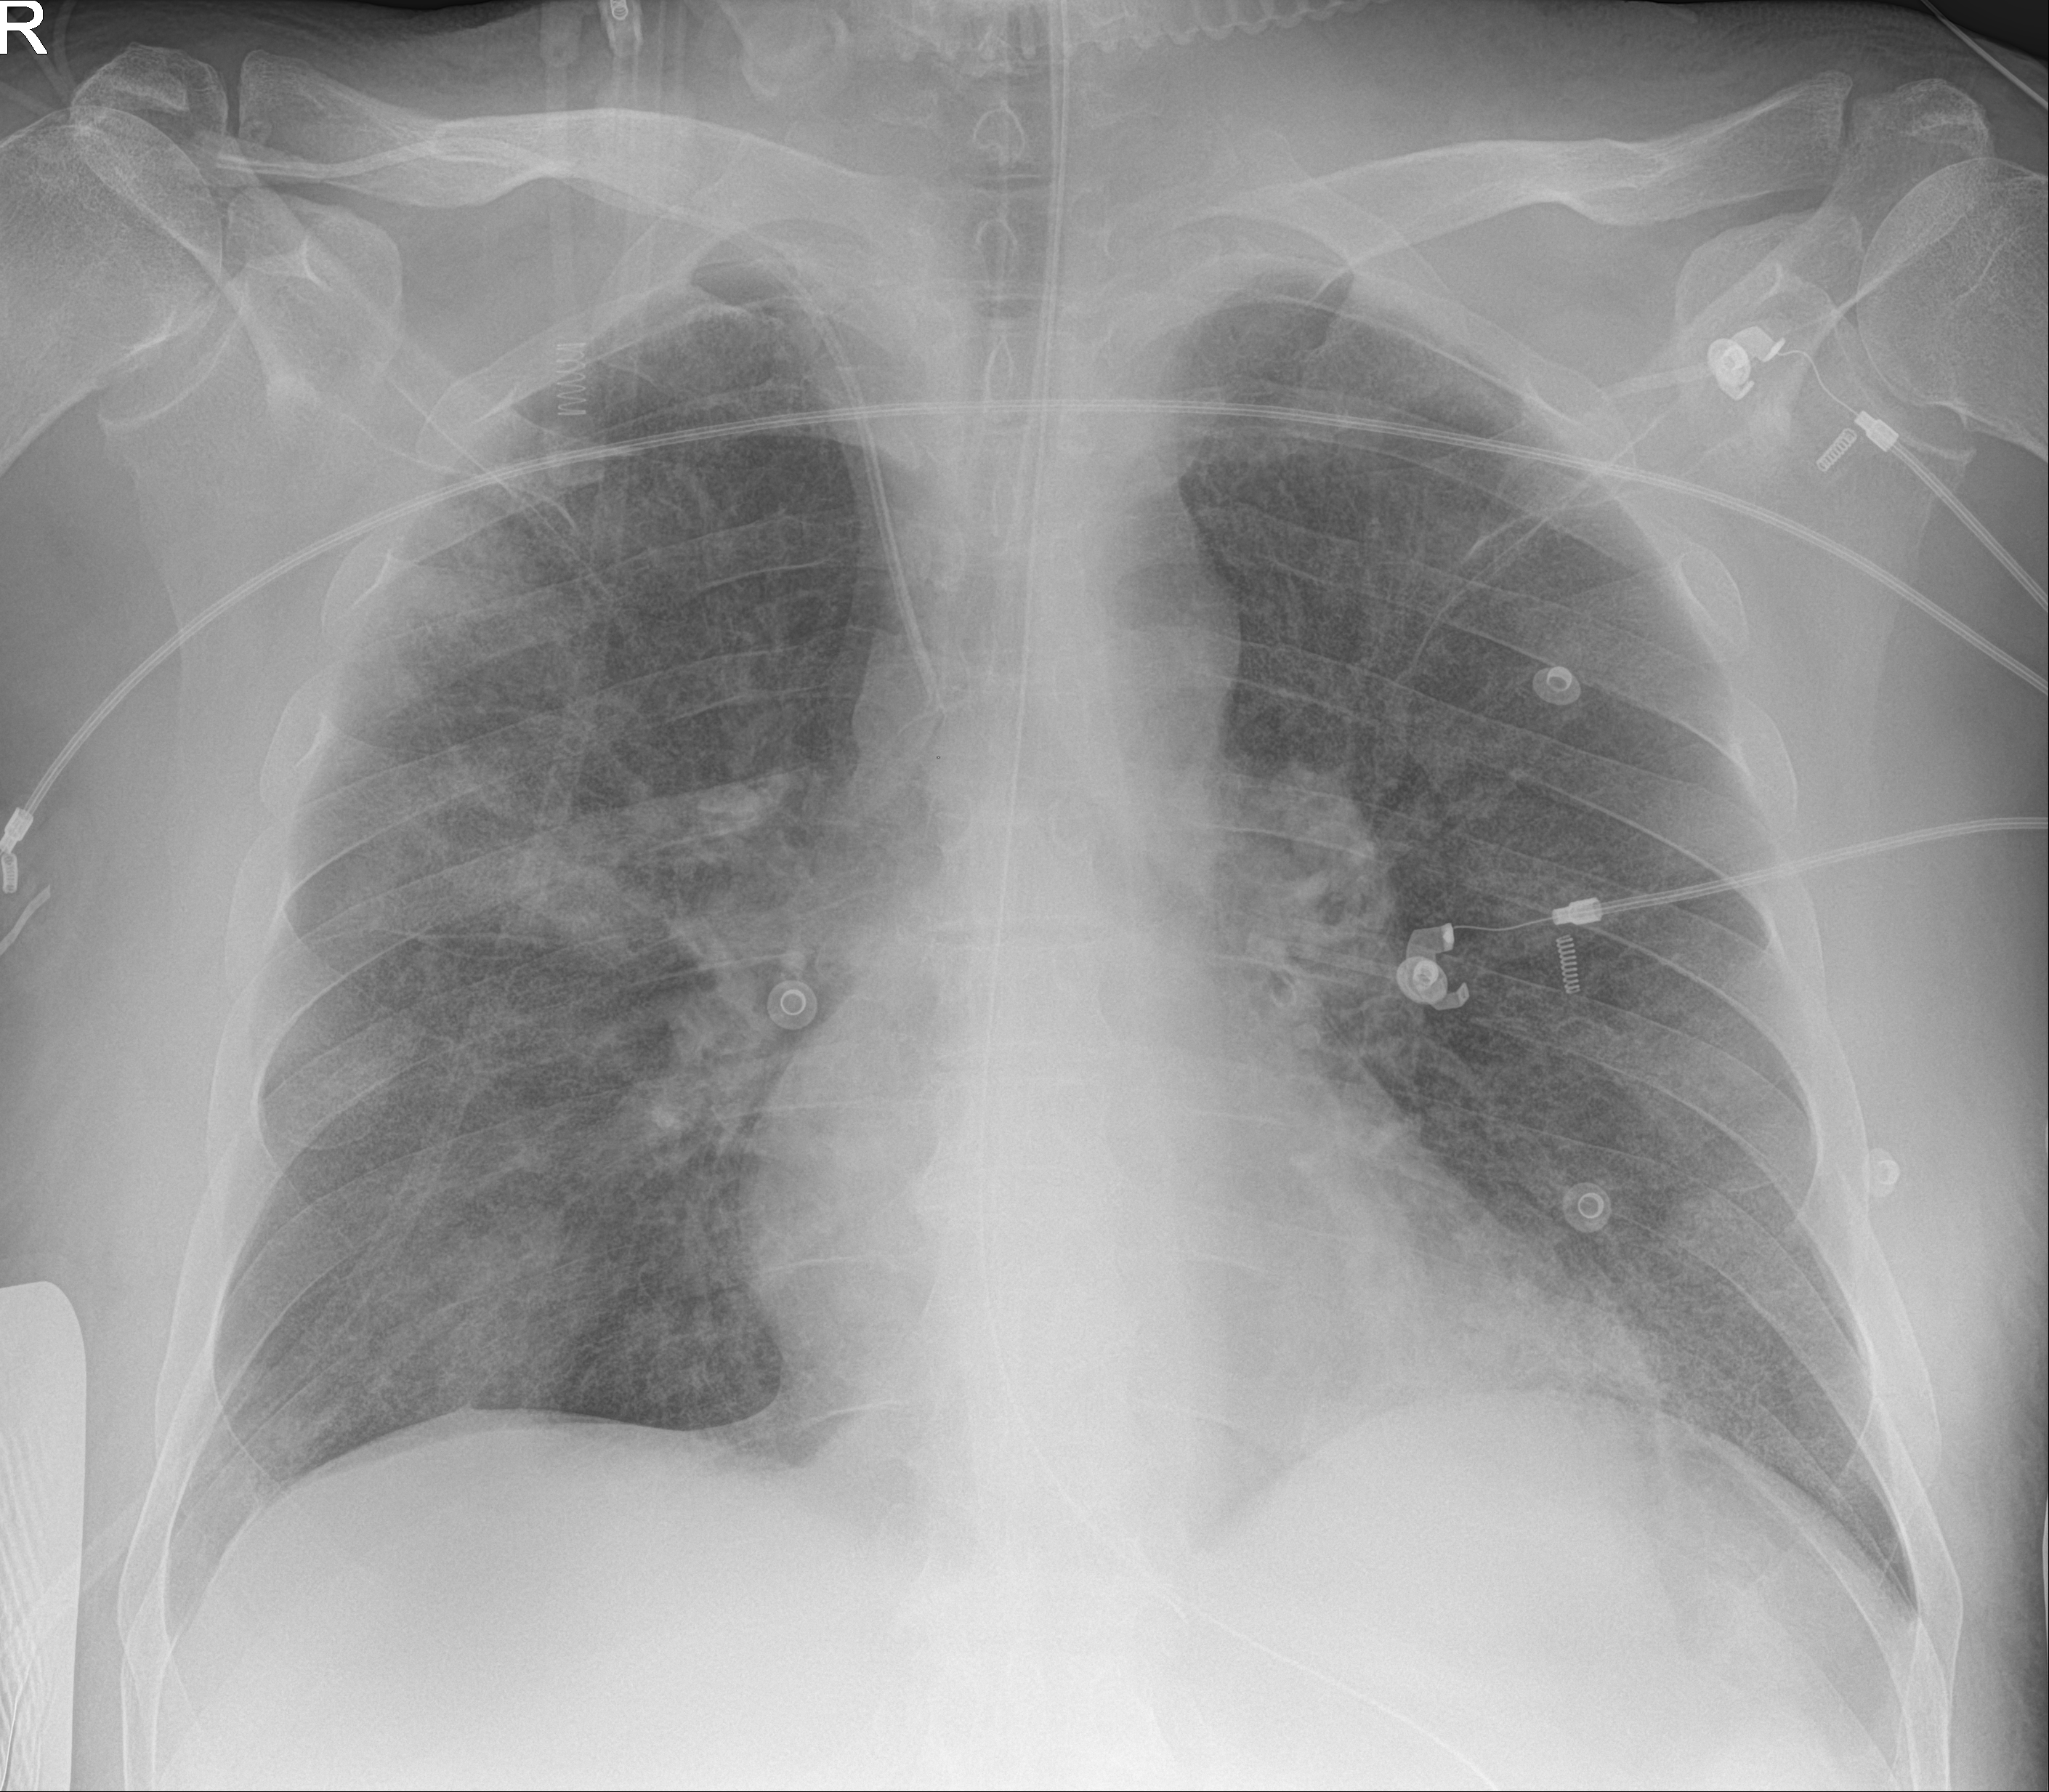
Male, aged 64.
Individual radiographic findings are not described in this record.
This is a chest radiograph in the anteroposterior (AP) projection.
Laboratory testing of a nasopharyngeal swab was positive for SARS-CoV-2.